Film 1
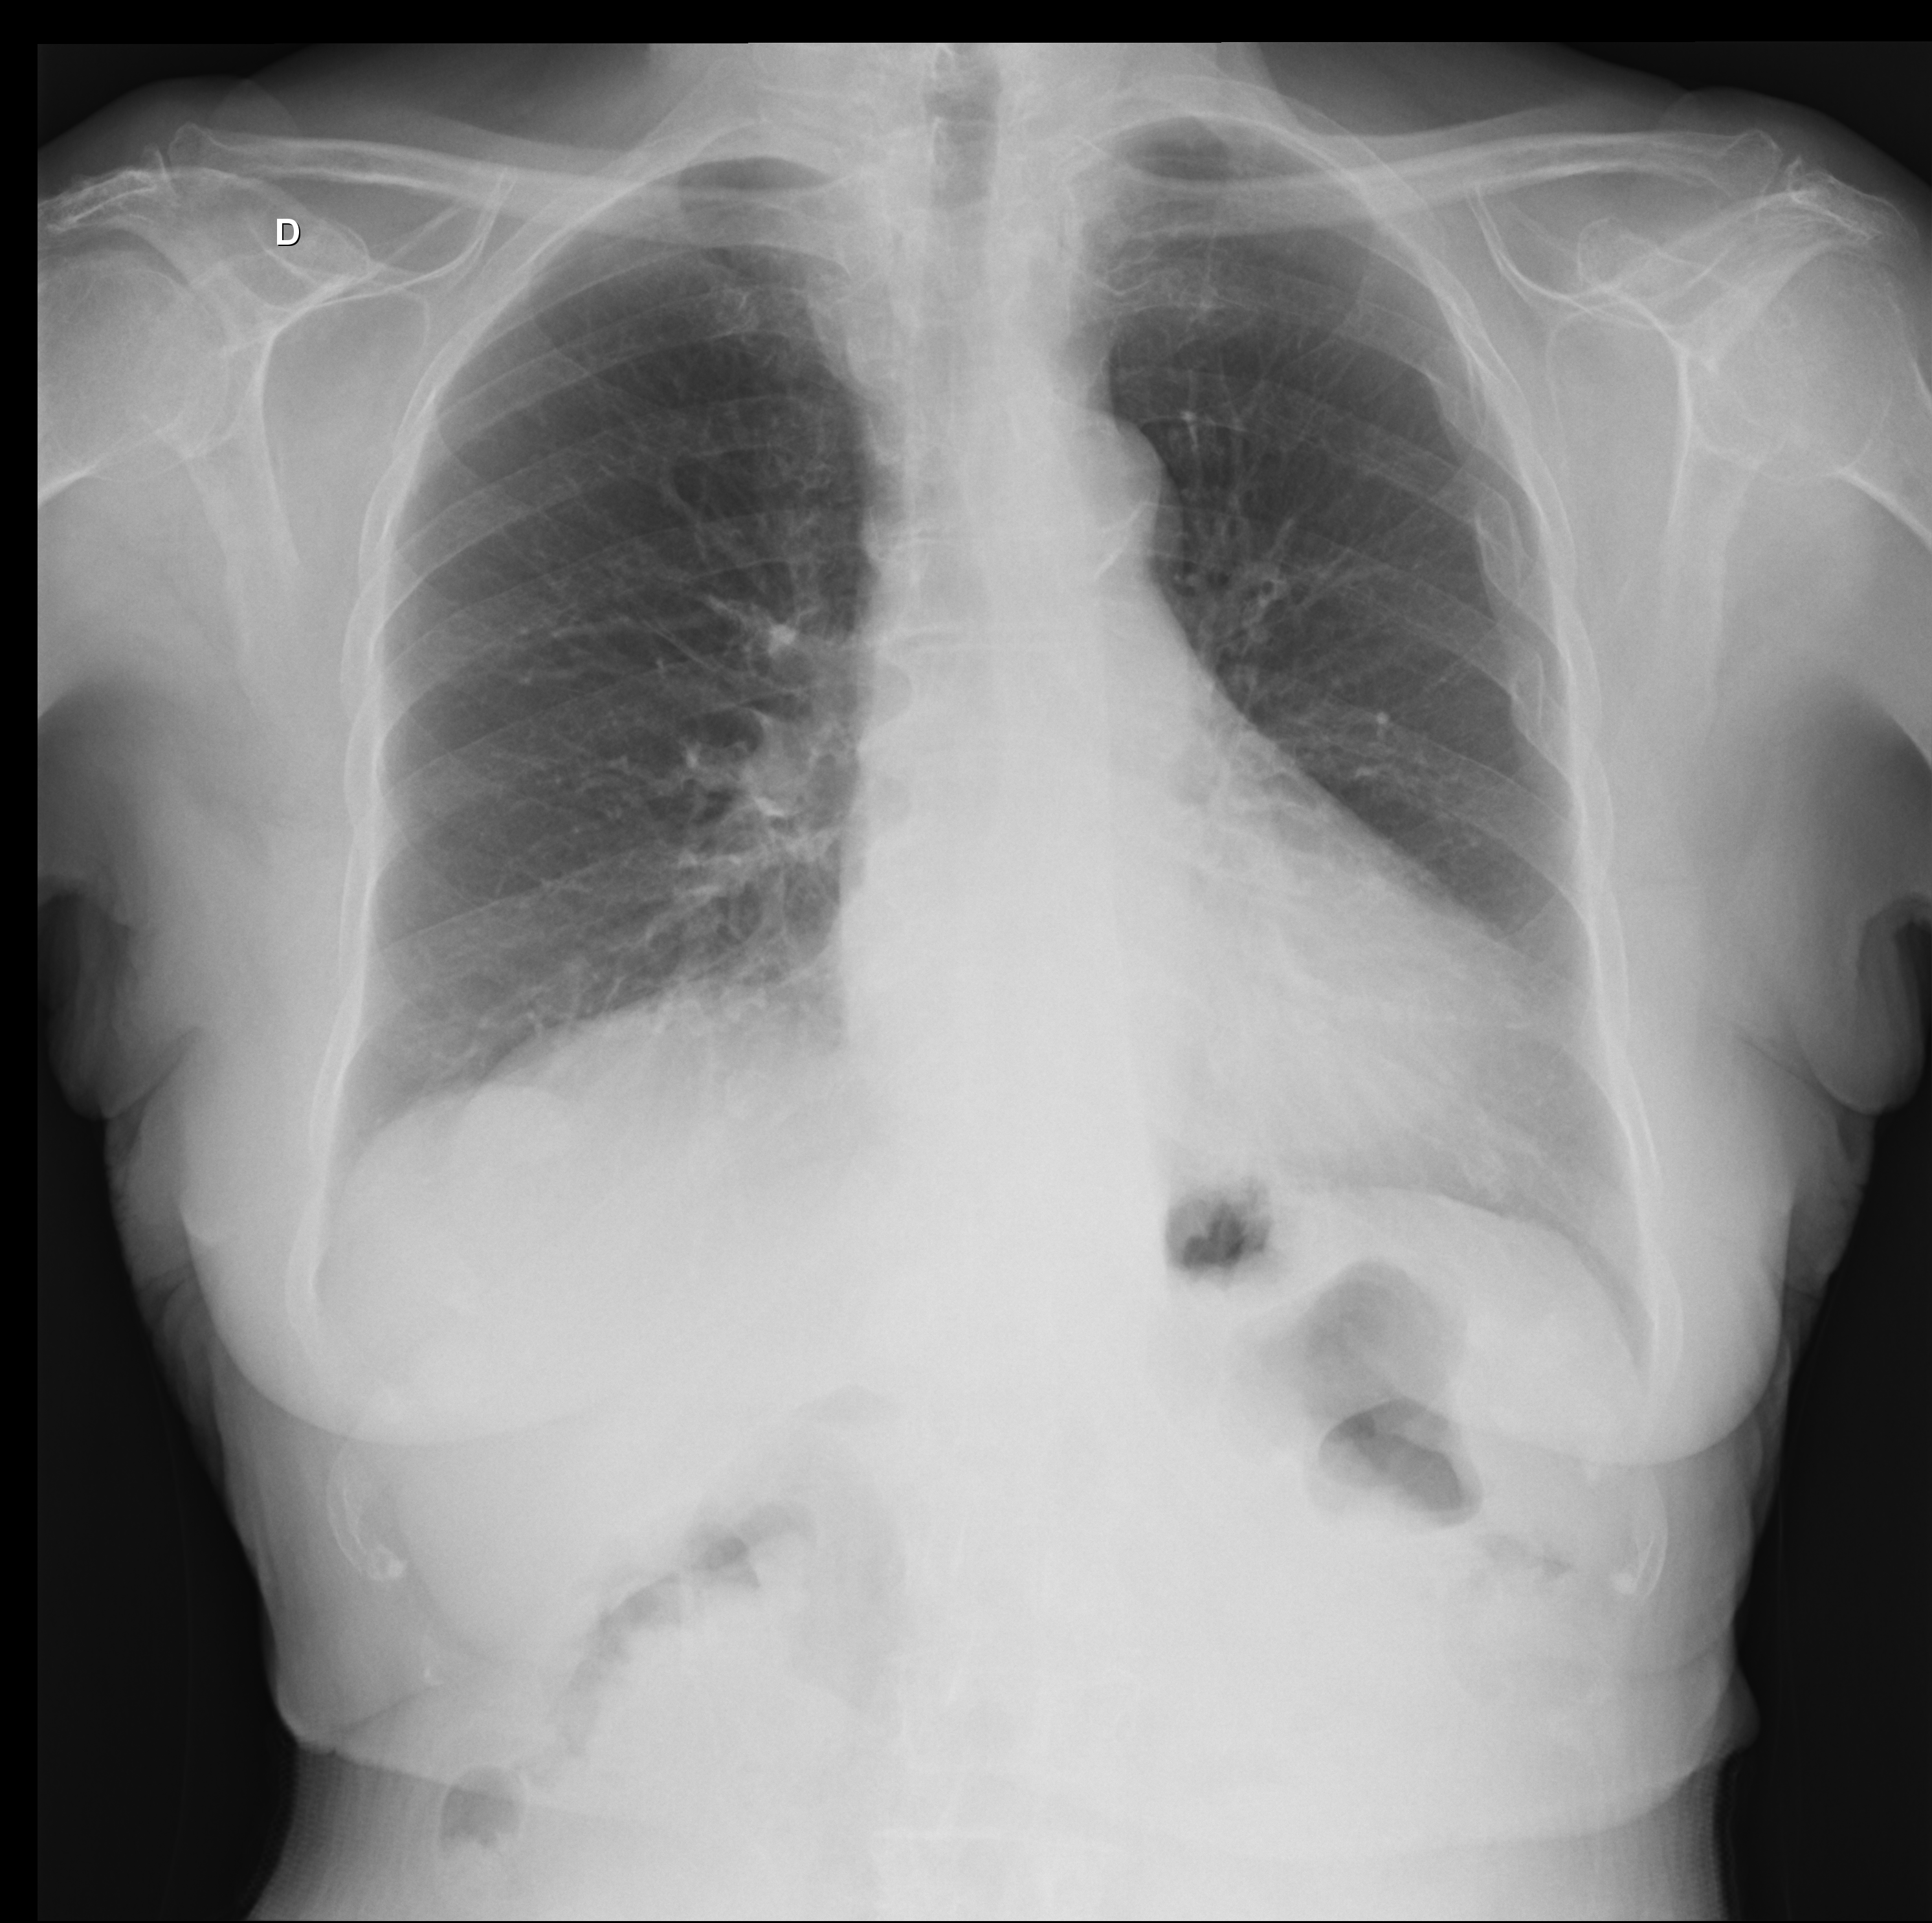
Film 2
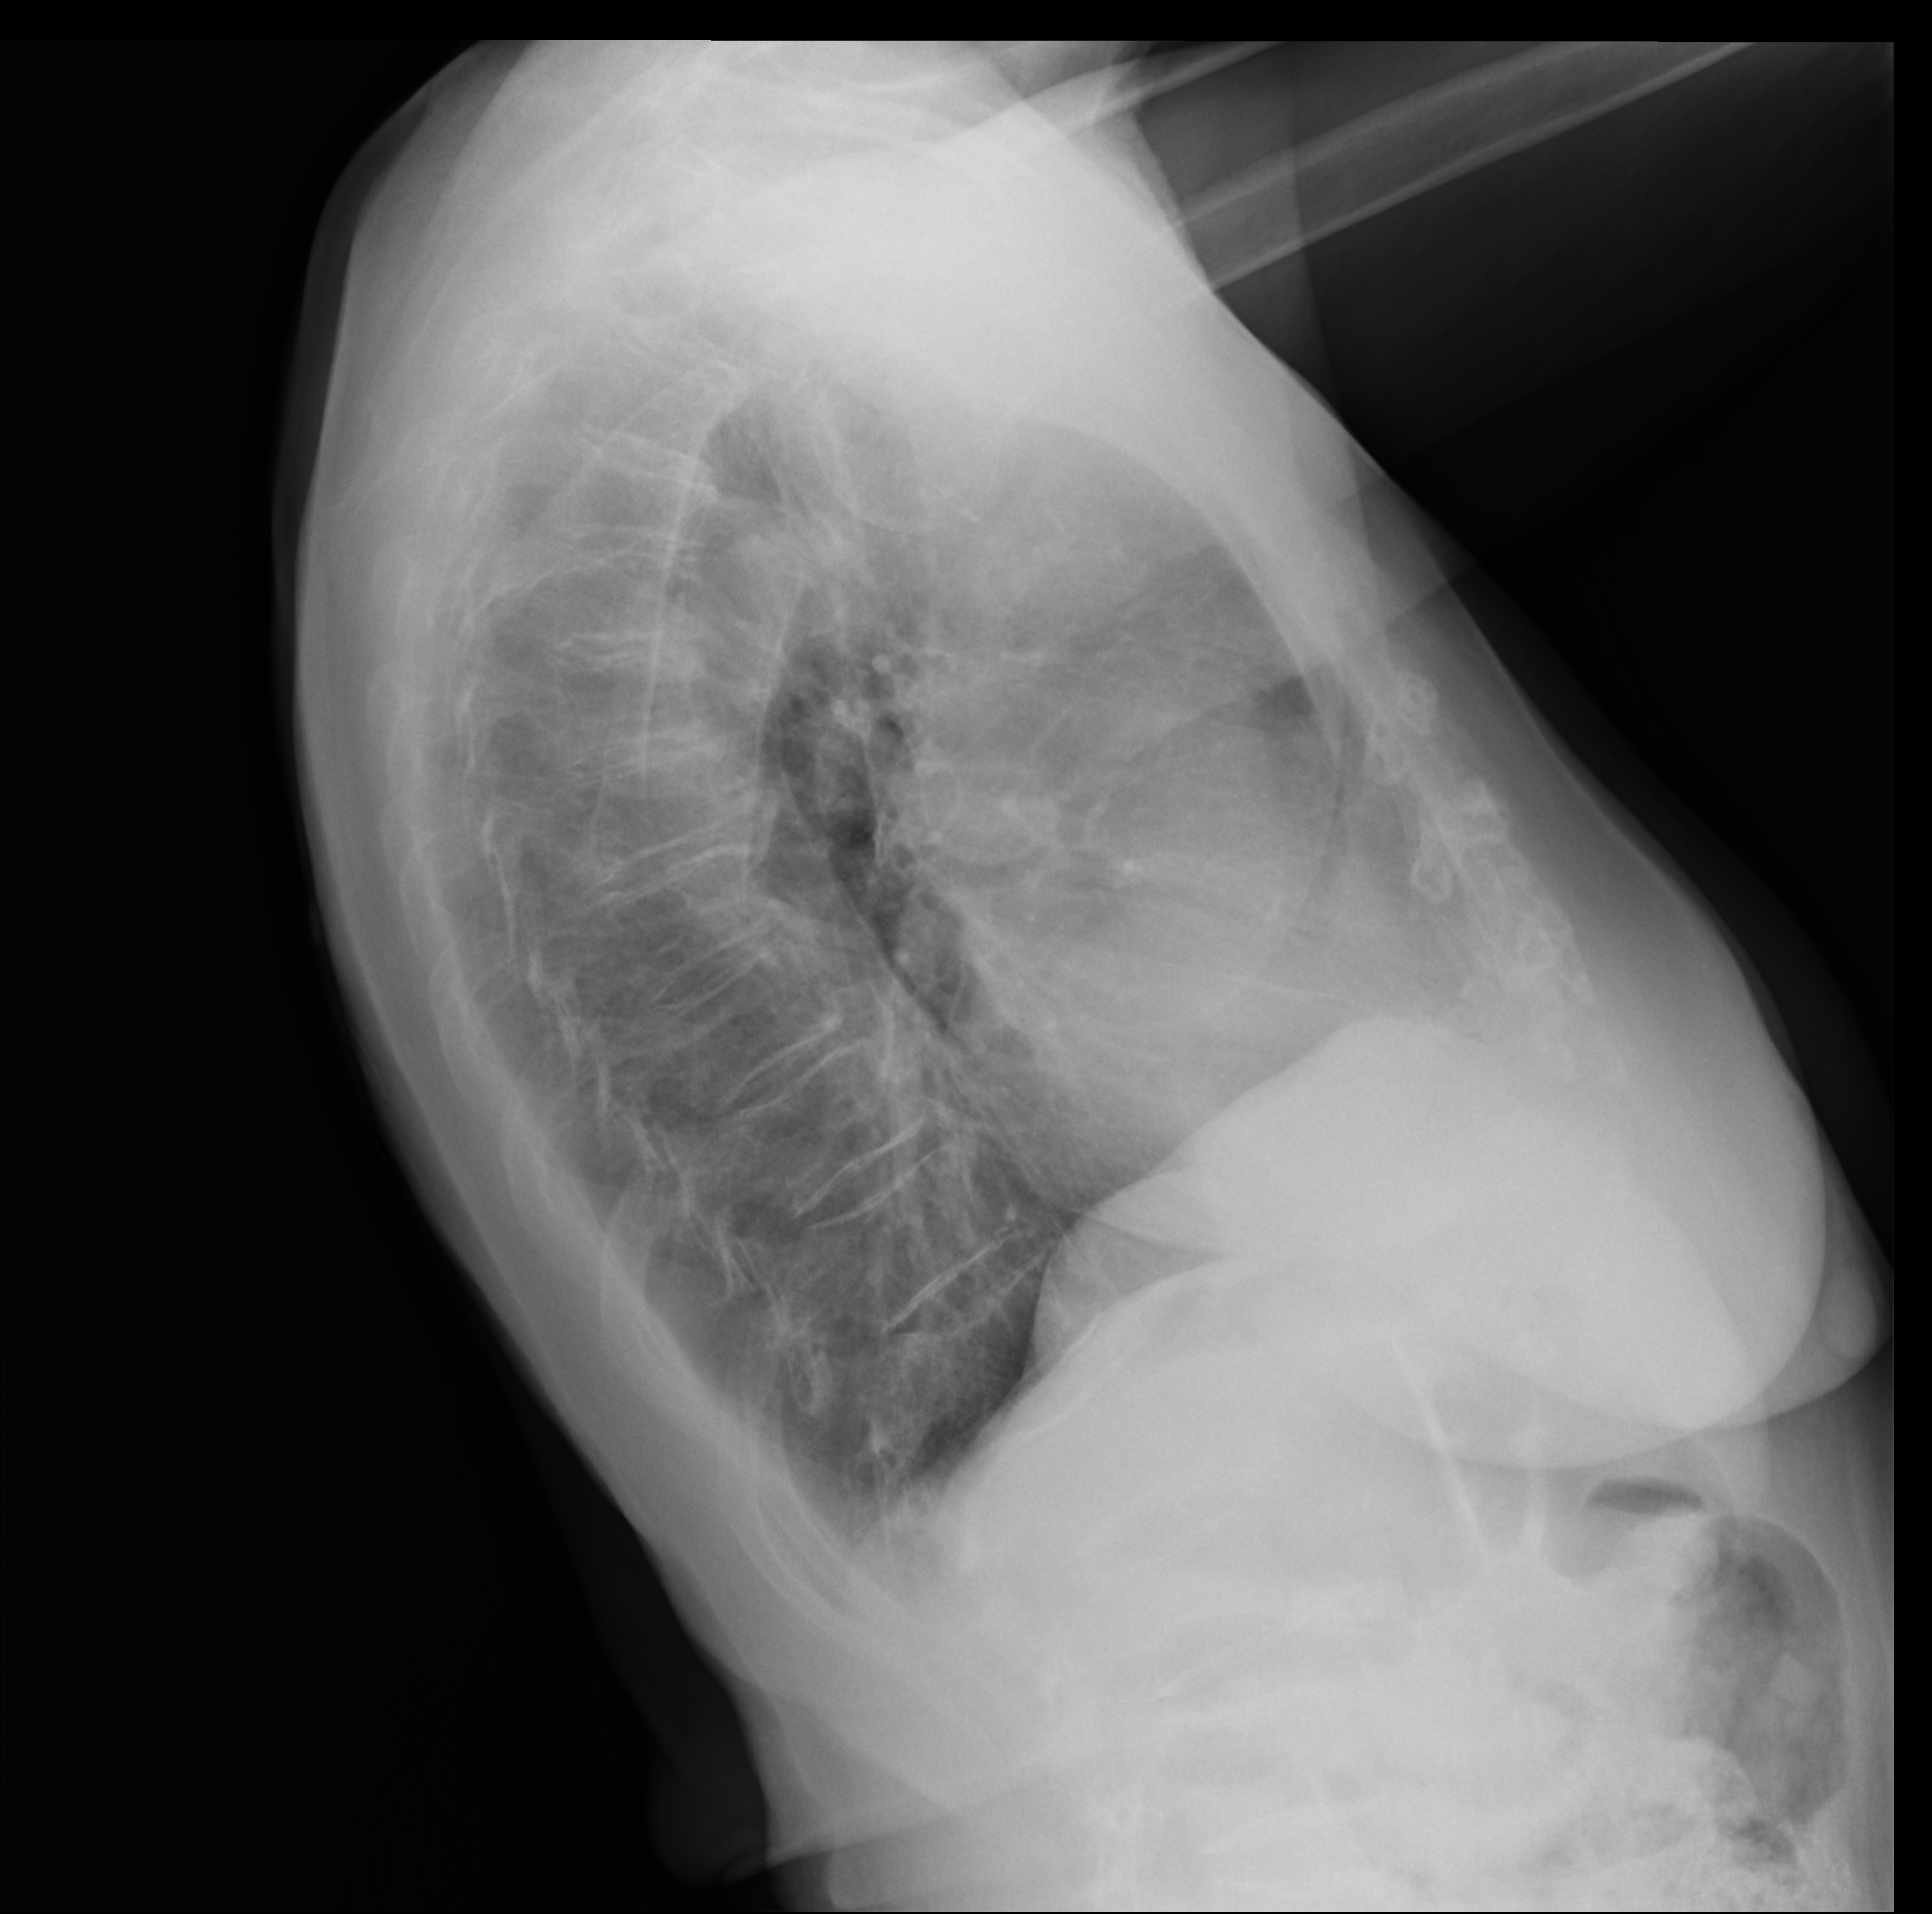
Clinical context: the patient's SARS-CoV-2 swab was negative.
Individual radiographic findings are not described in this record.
Examination: chest radiography. Views: PA (Film 1), lateral (Film 2).
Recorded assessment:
No apparent lung abnormality.